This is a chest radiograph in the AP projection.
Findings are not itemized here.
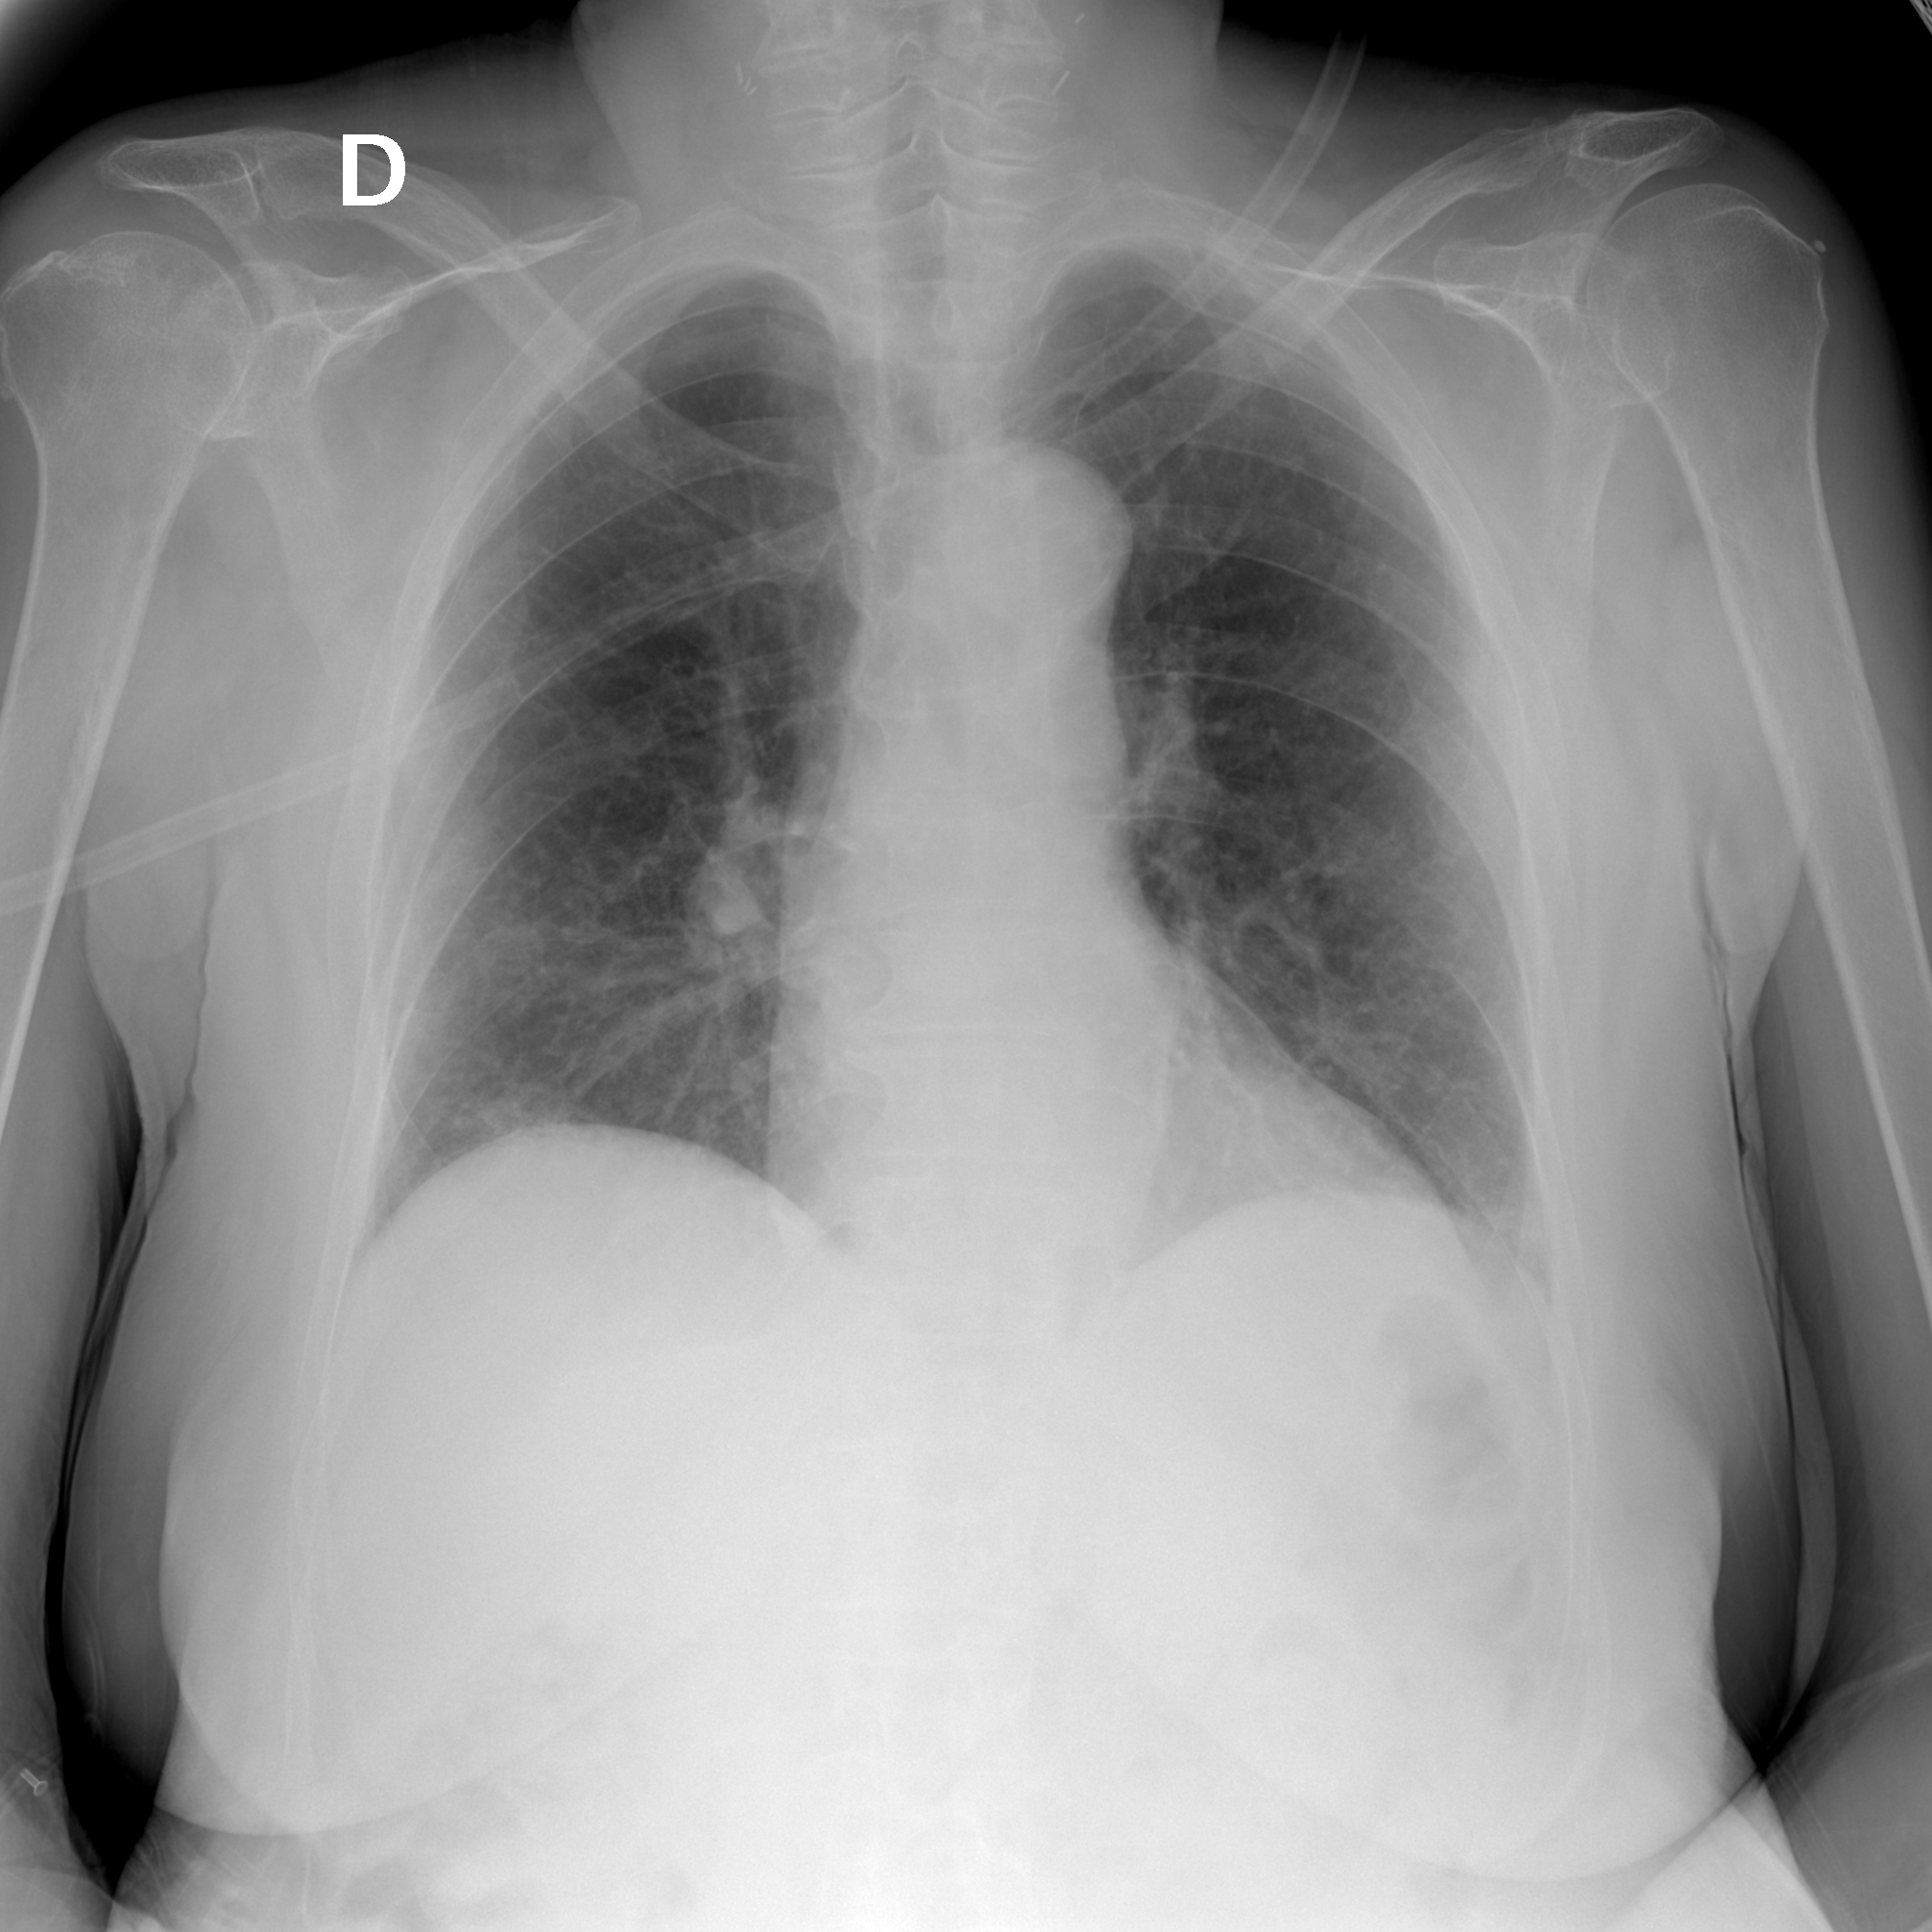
A nasopharyngeal swab confirmed SARS-CoV-2 infection in this patient.